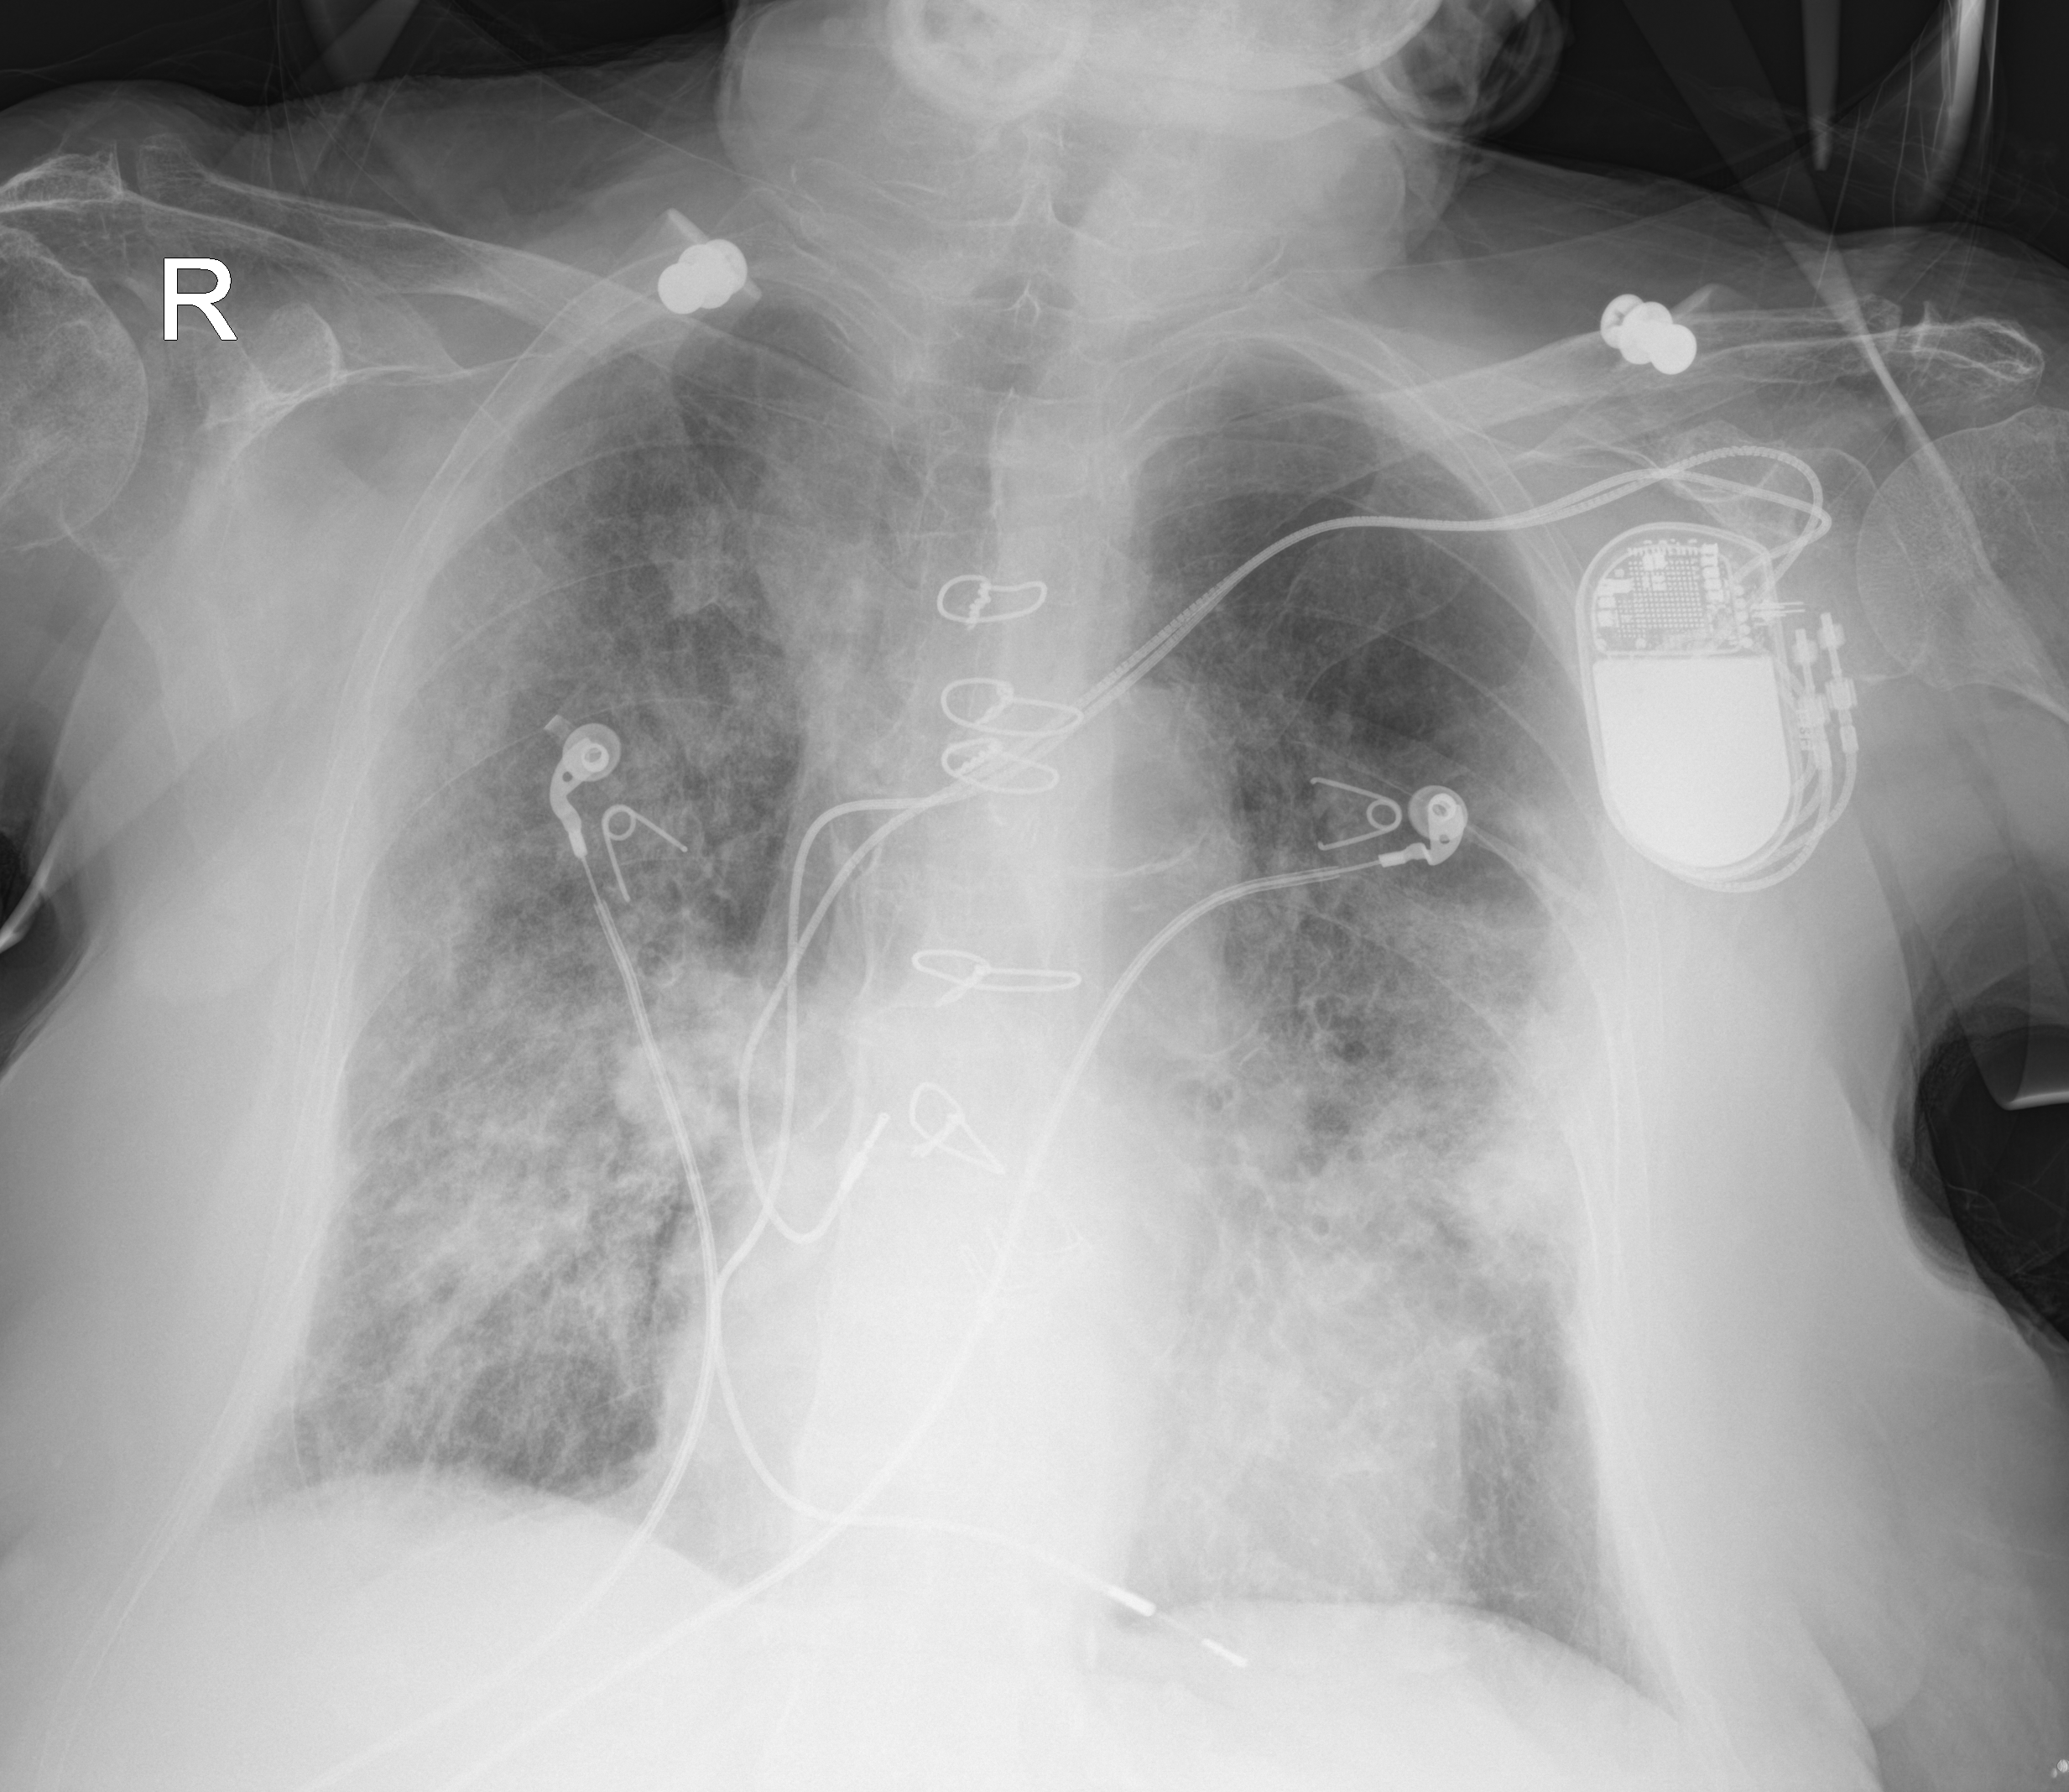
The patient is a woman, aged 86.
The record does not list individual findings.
This is a chest radiograph in the anteroposterior (AP) projection.
The nasopharyngeal swab was positive for SARS-CoV-2.